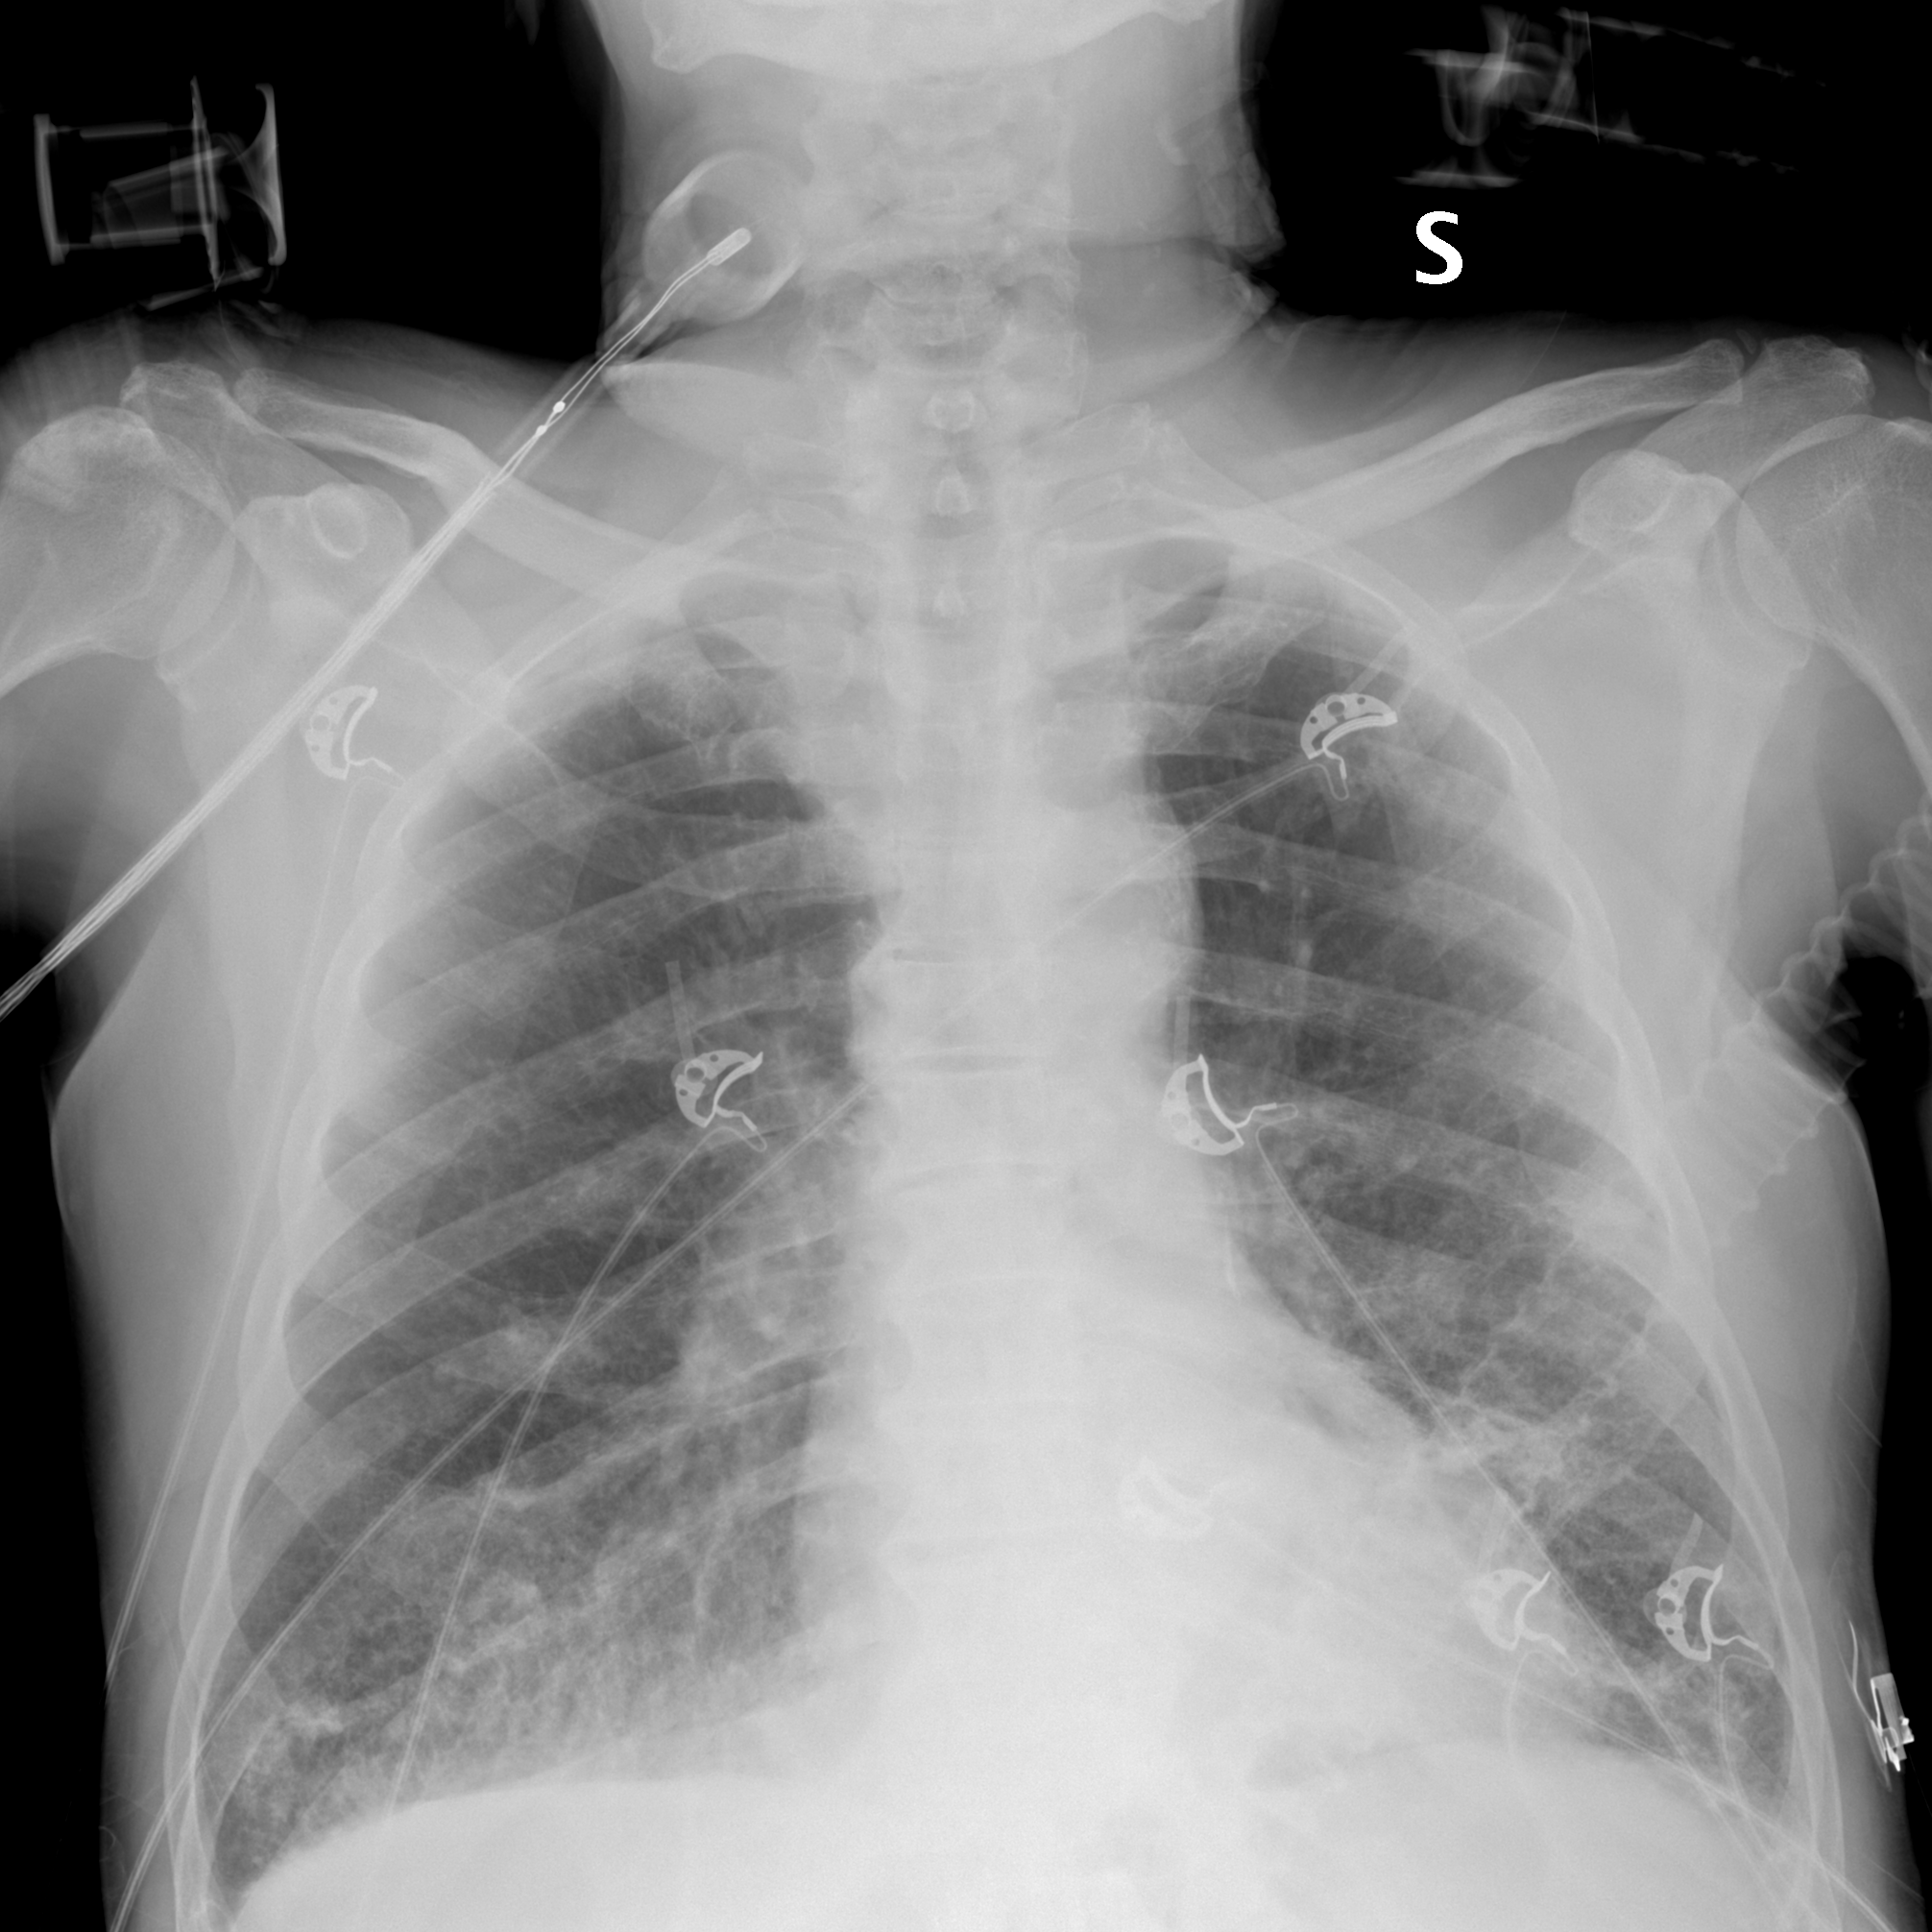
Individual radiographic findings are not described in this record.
Examination: chest X-ray
Projection: AP
COVID-19 swab: positive